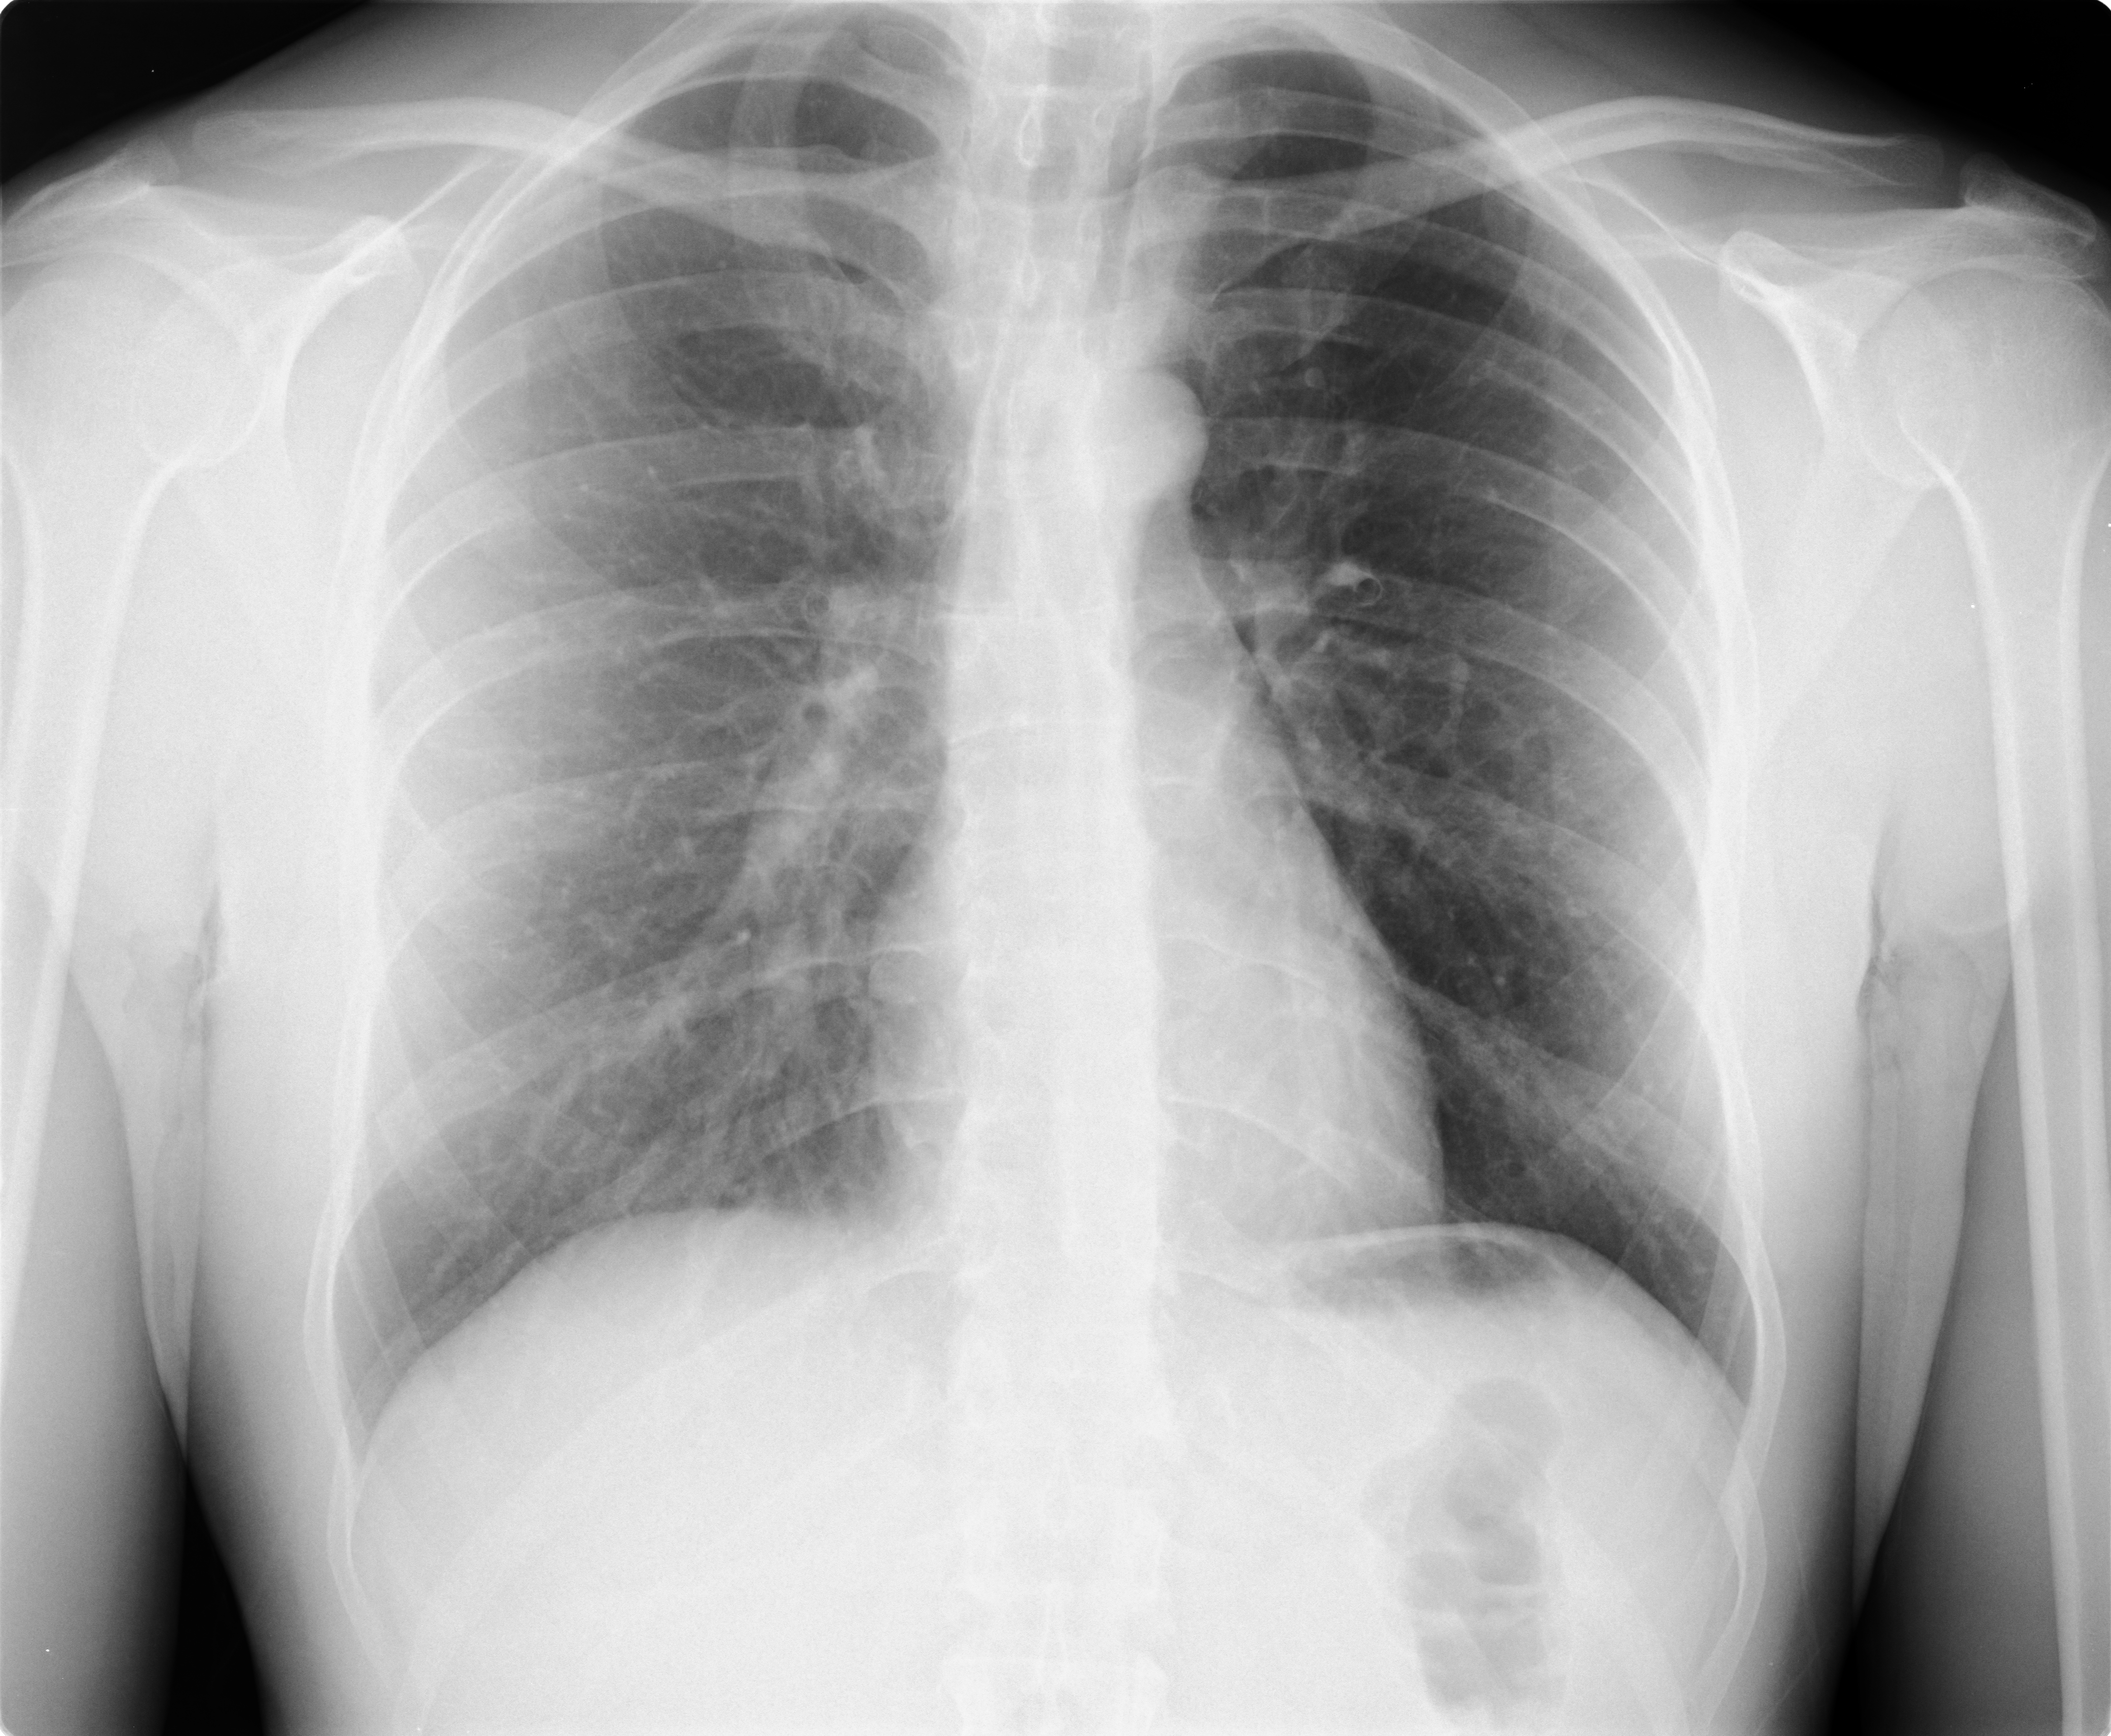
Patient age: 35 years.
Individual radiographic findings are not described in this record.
{"exam": "CXR", "sex": "male", "radiologist_review": "no apparent lung pathology", "covid19_swab": "positive (virus detected)"}